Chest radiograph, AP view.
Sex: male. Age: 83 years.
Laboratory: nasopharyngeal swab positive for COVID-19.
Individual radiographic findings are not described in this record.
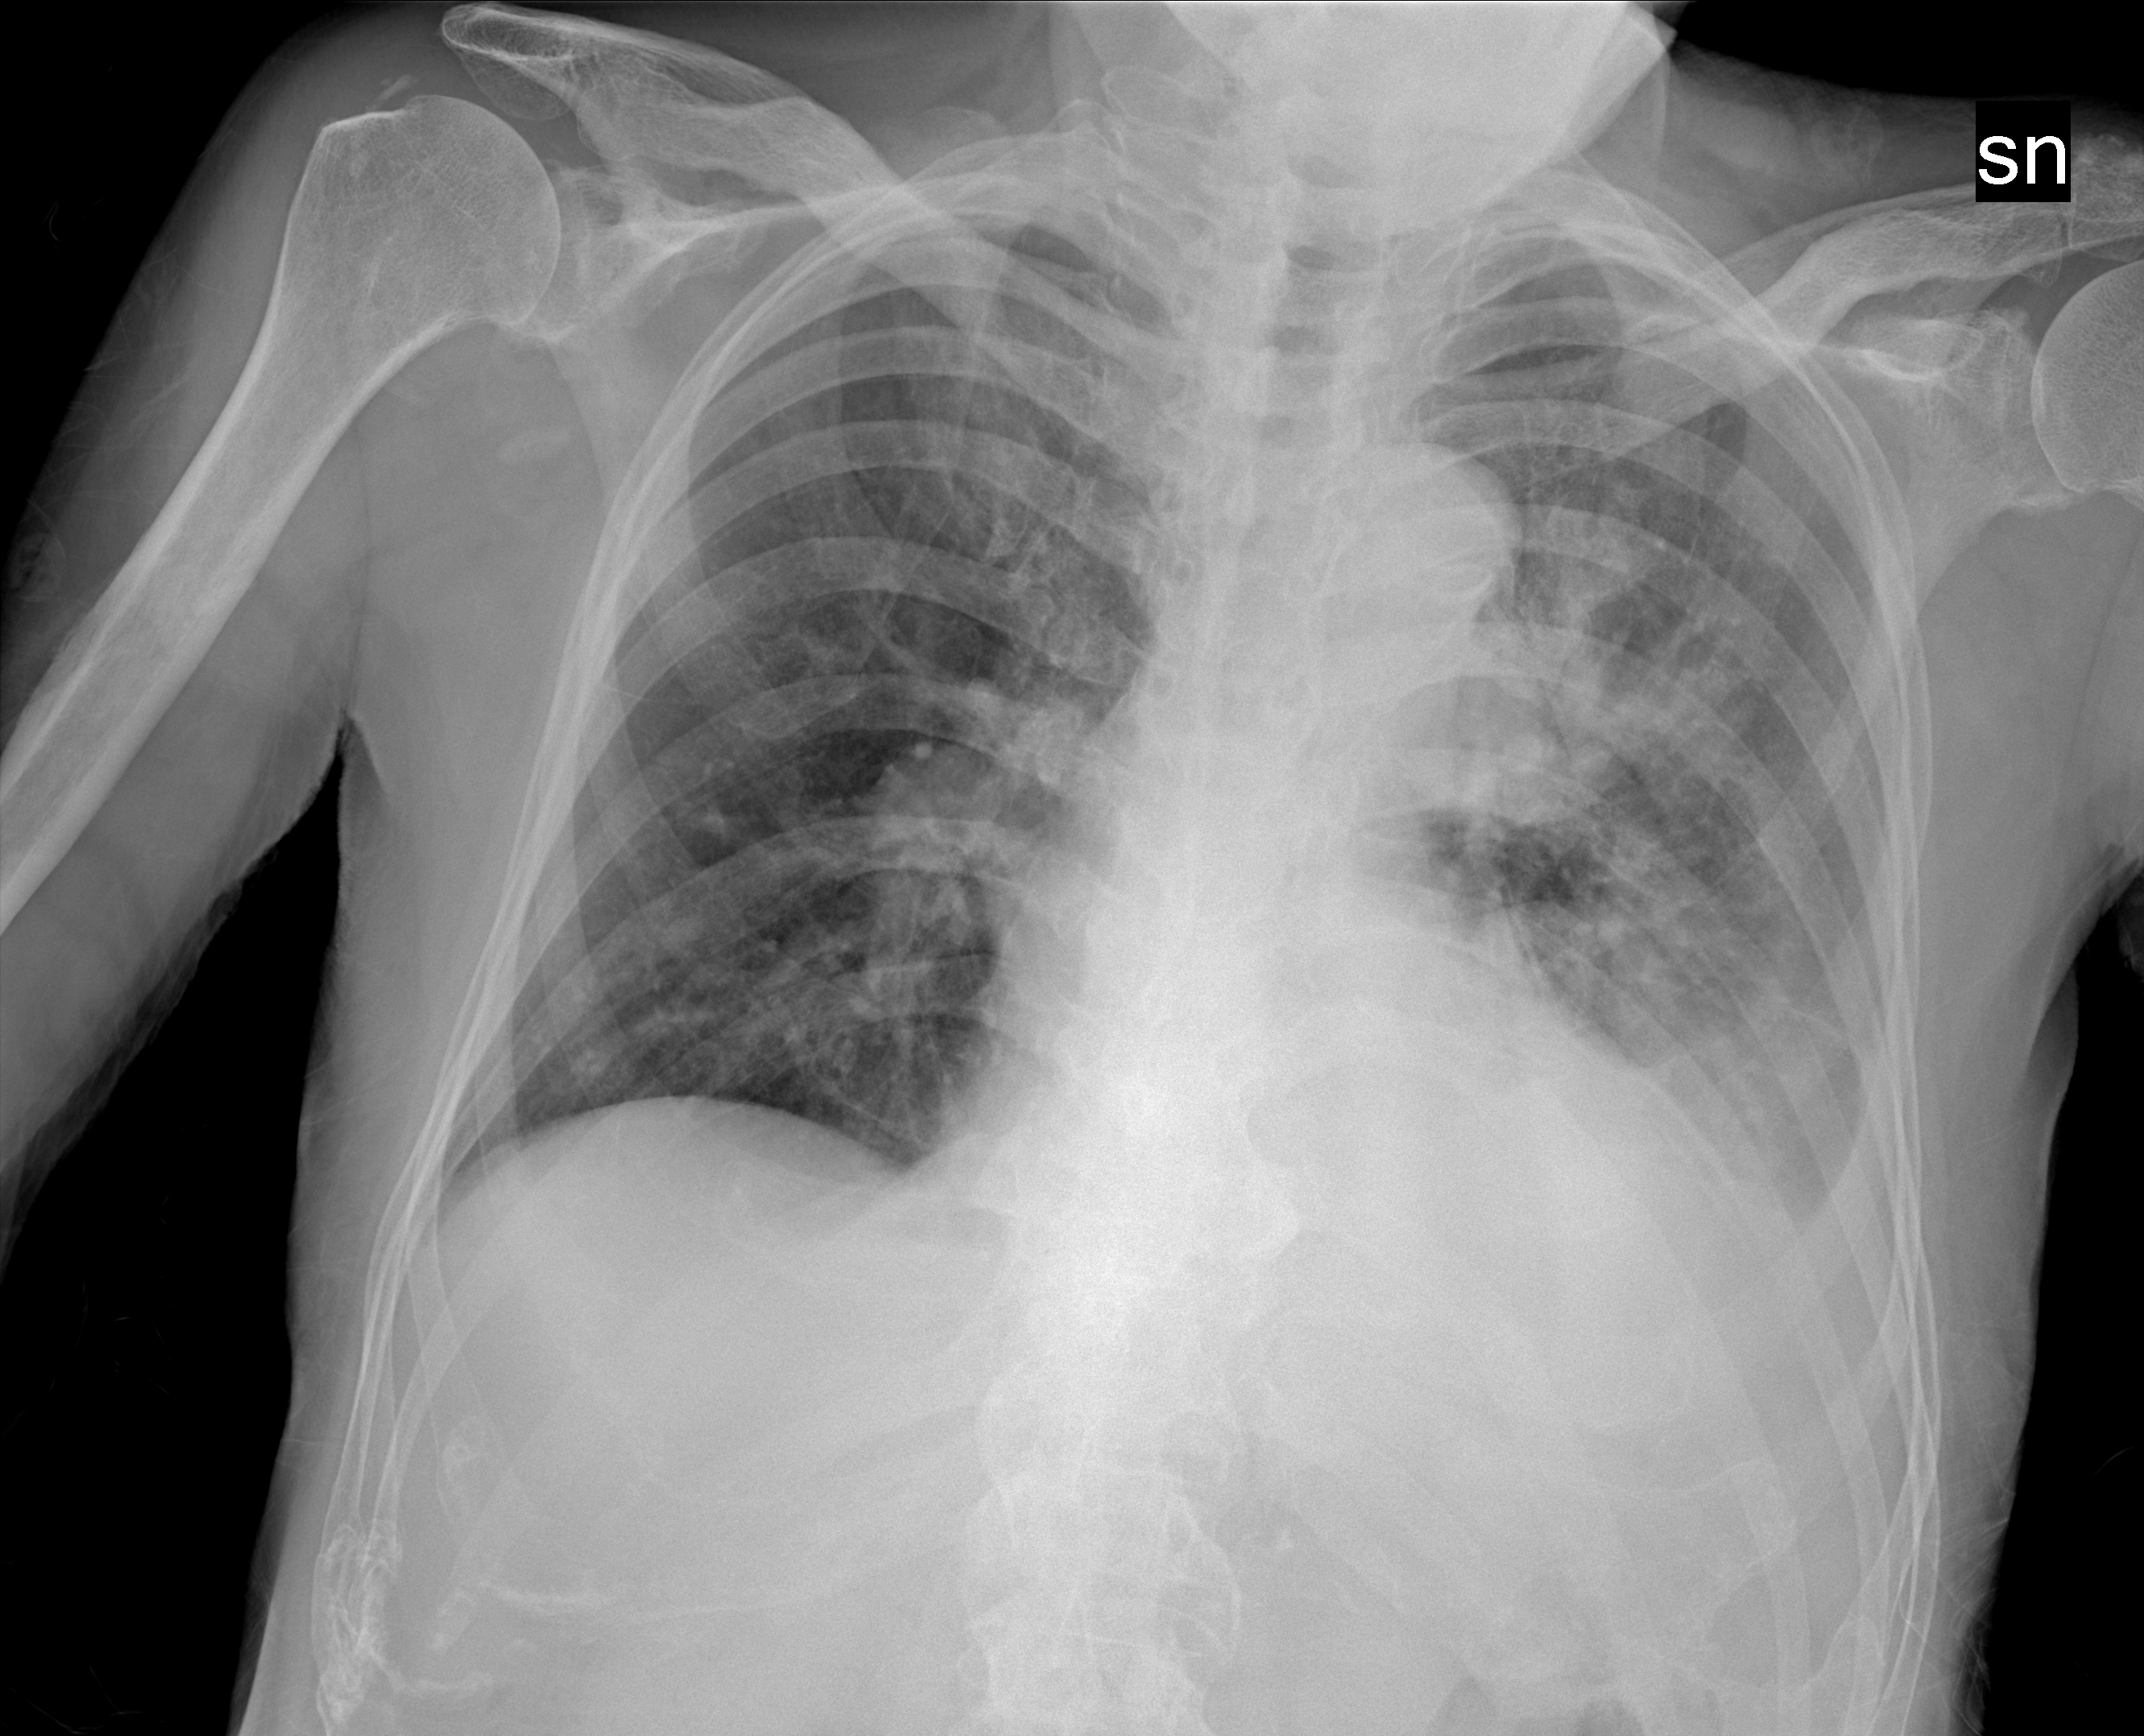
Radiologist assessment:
Radiological finding recorded.